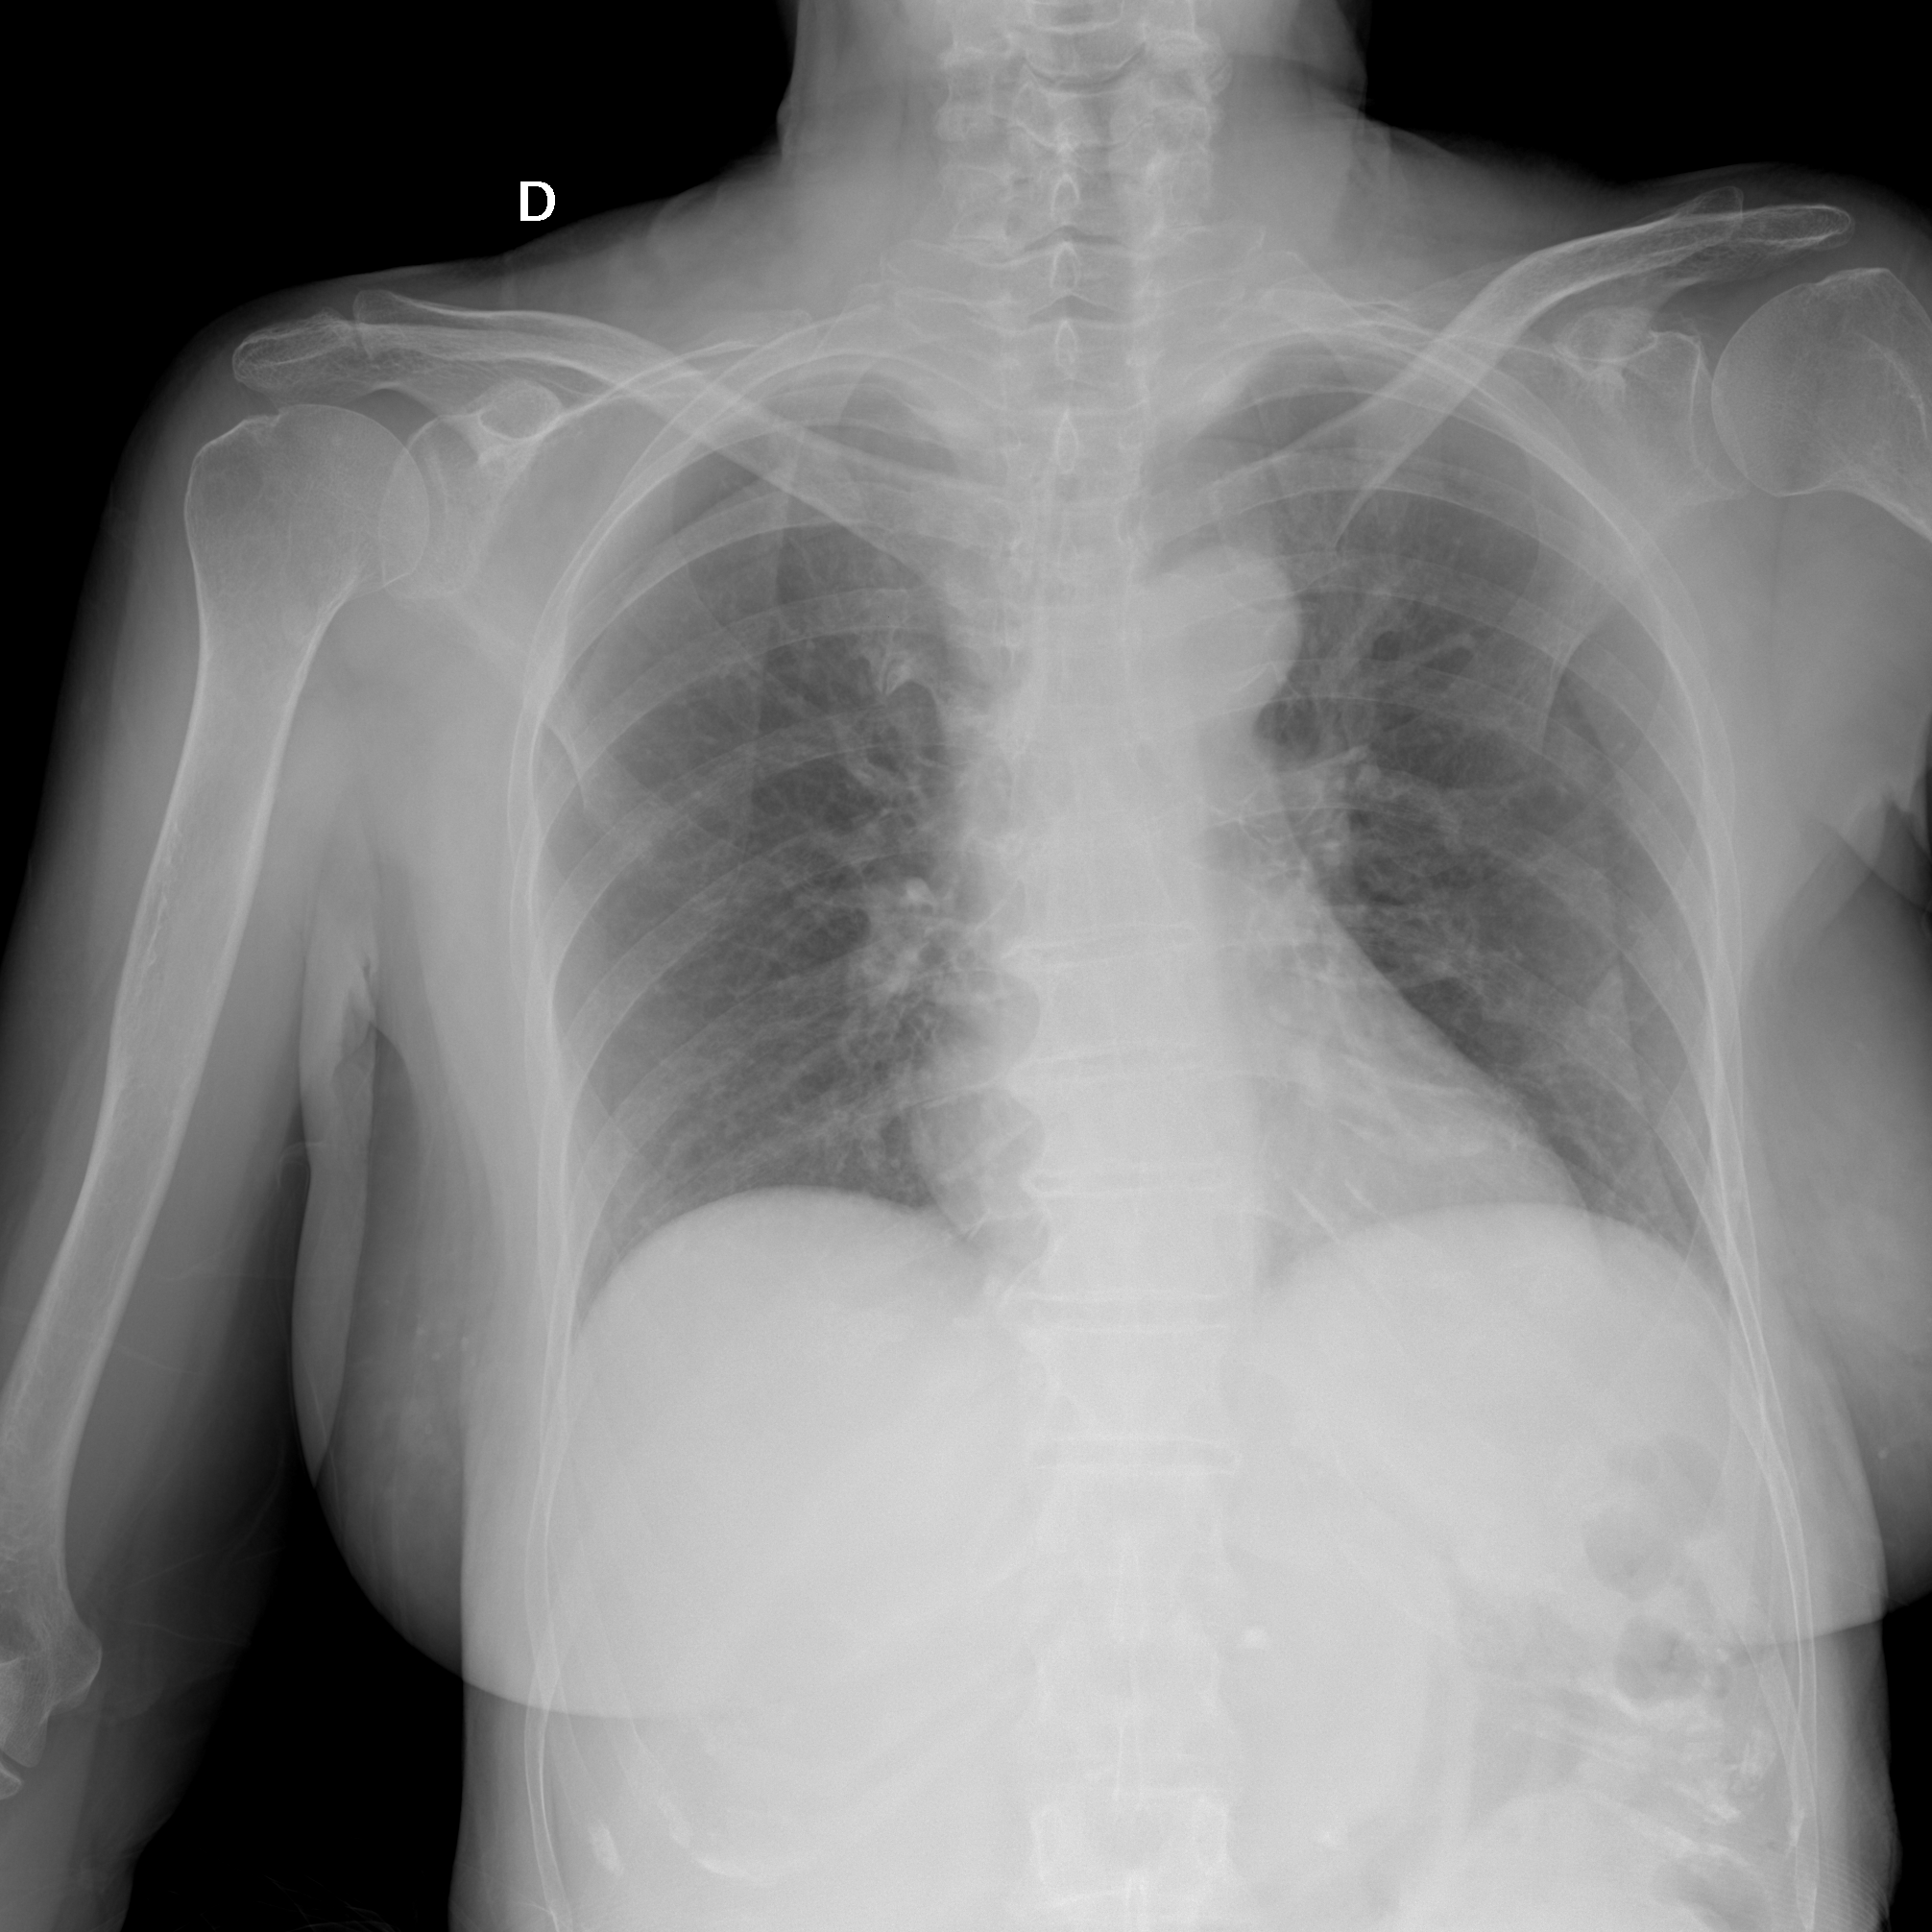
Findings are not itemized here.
{"exam": "CXR", "projection": "AP", "covid19_swab": "negative (virus not detected)", "recorded_assessment": "no apparent lung finding recorded"}